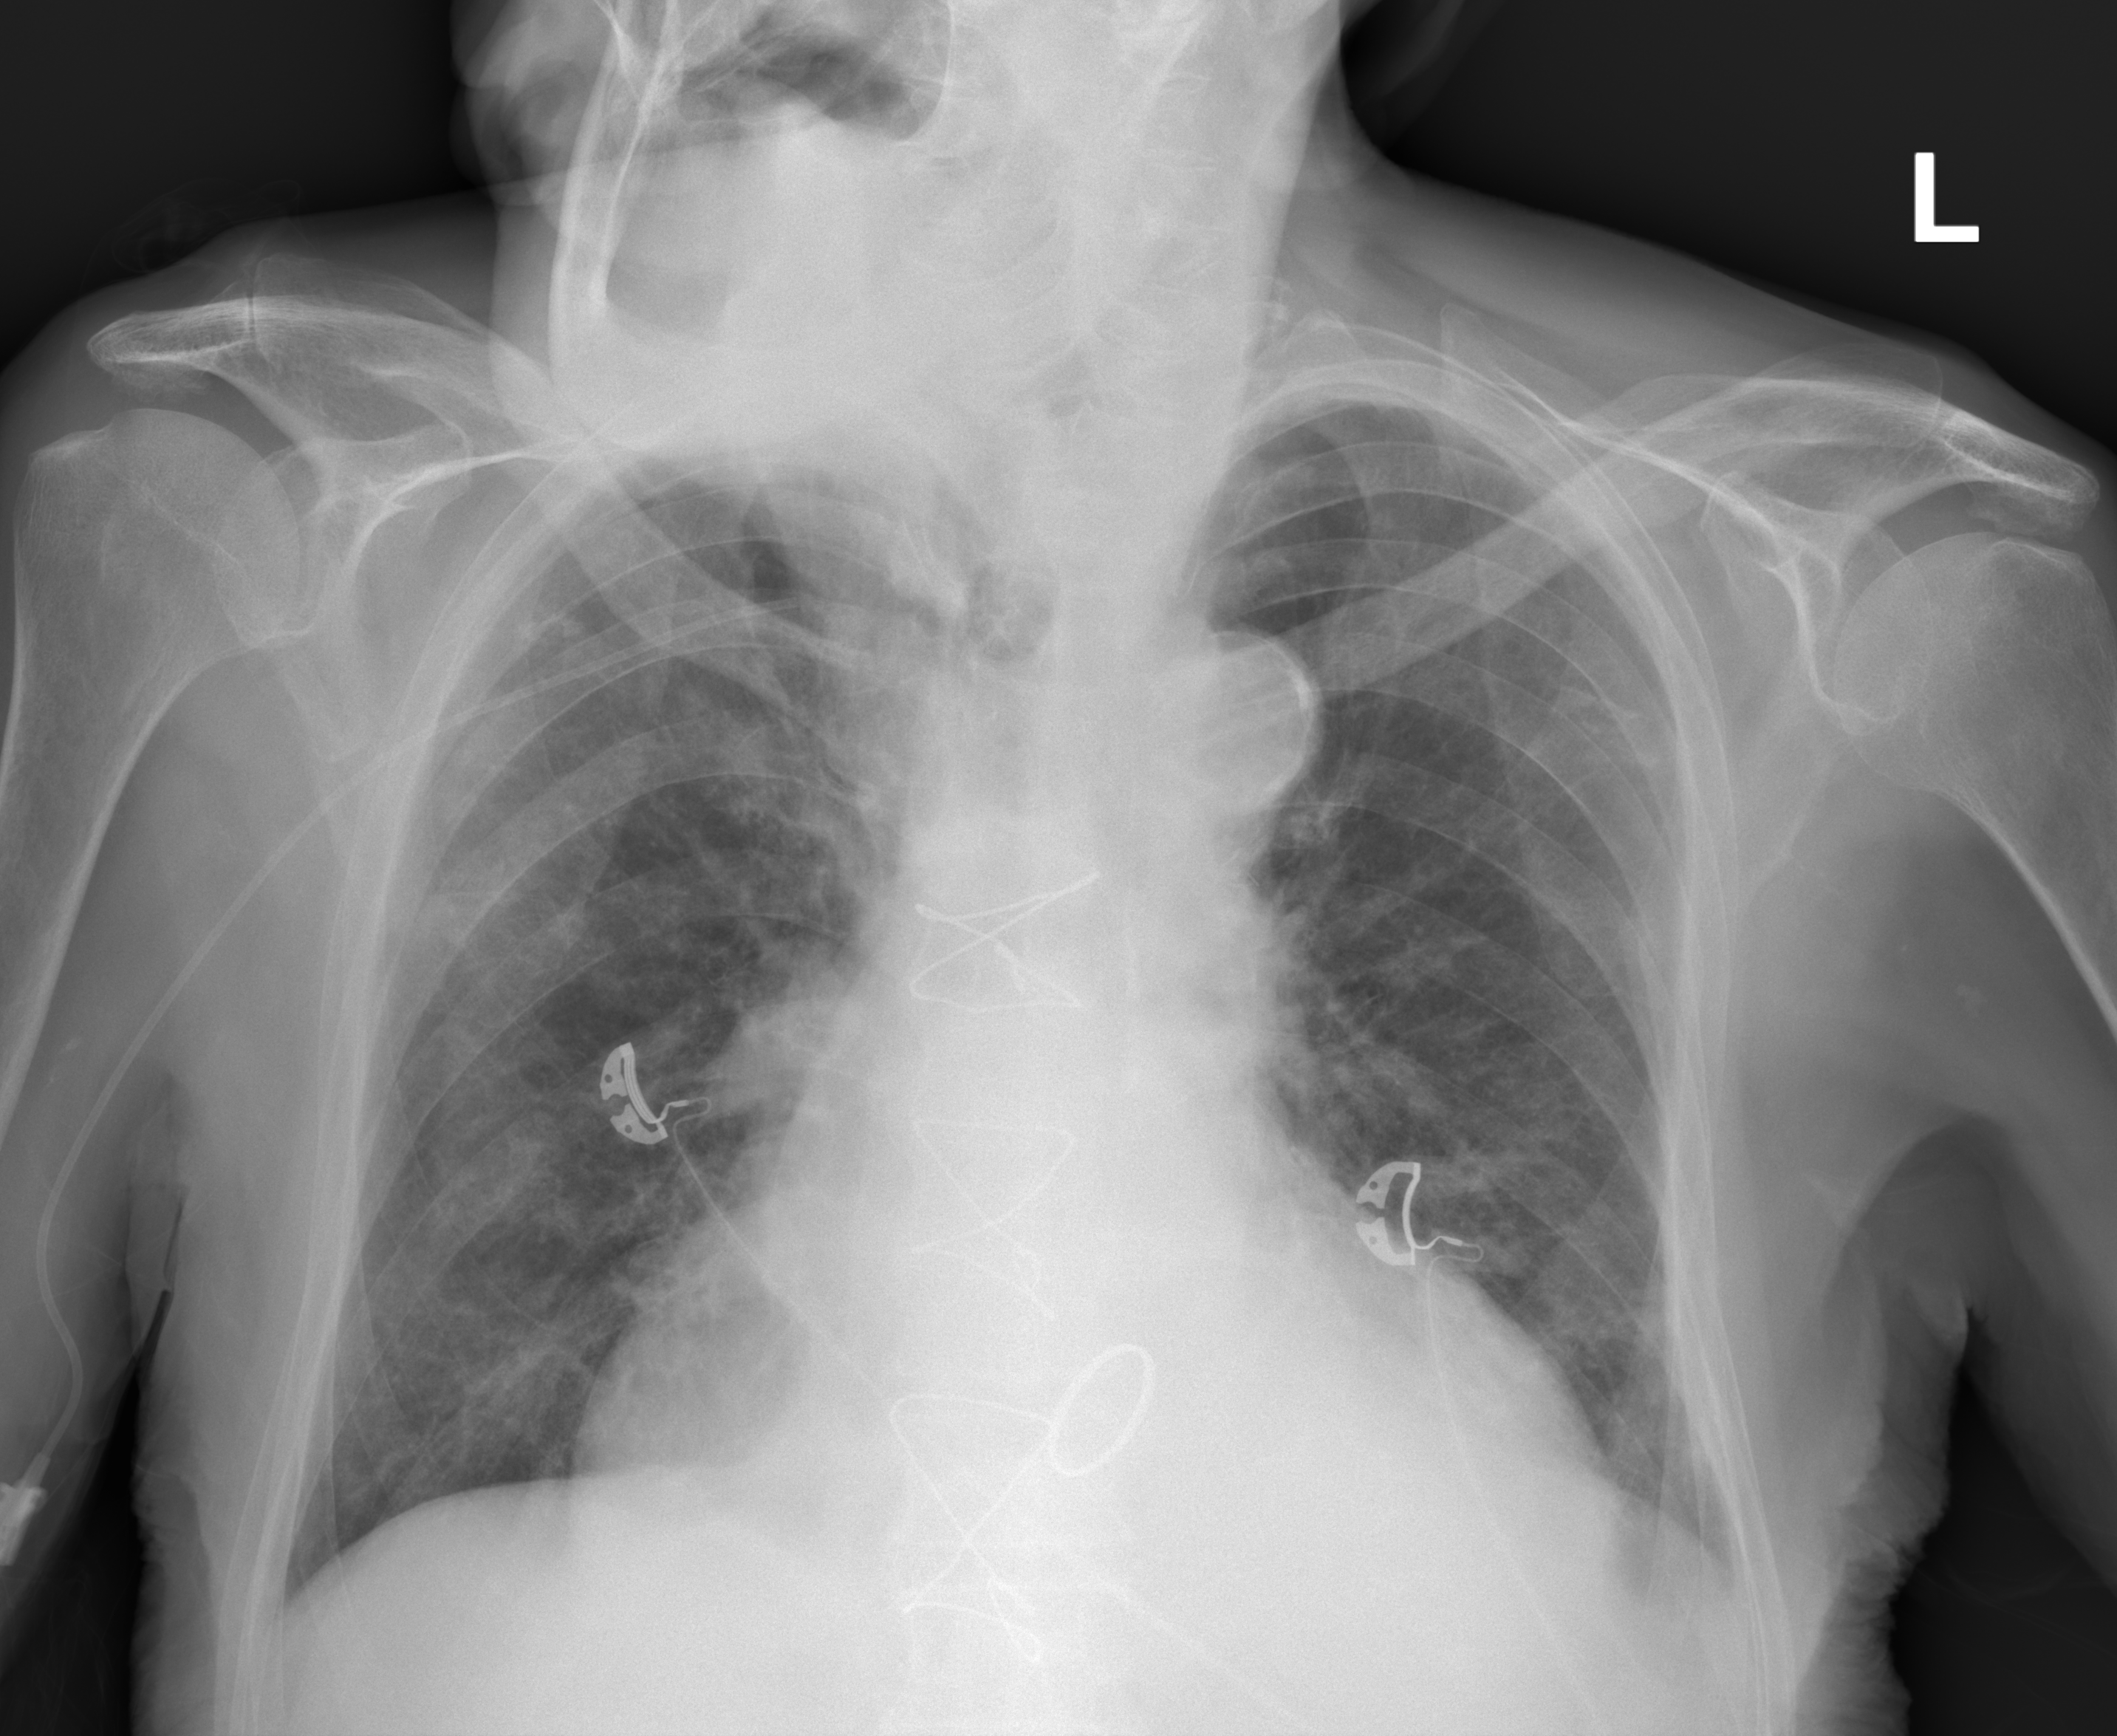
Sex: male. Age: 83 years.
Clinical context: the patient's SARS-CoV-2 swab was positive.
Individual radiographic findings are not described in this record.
This is a chest radiograph in the AP (anteroposterior) projection.
According to the record, there is no apparent lung pathology.